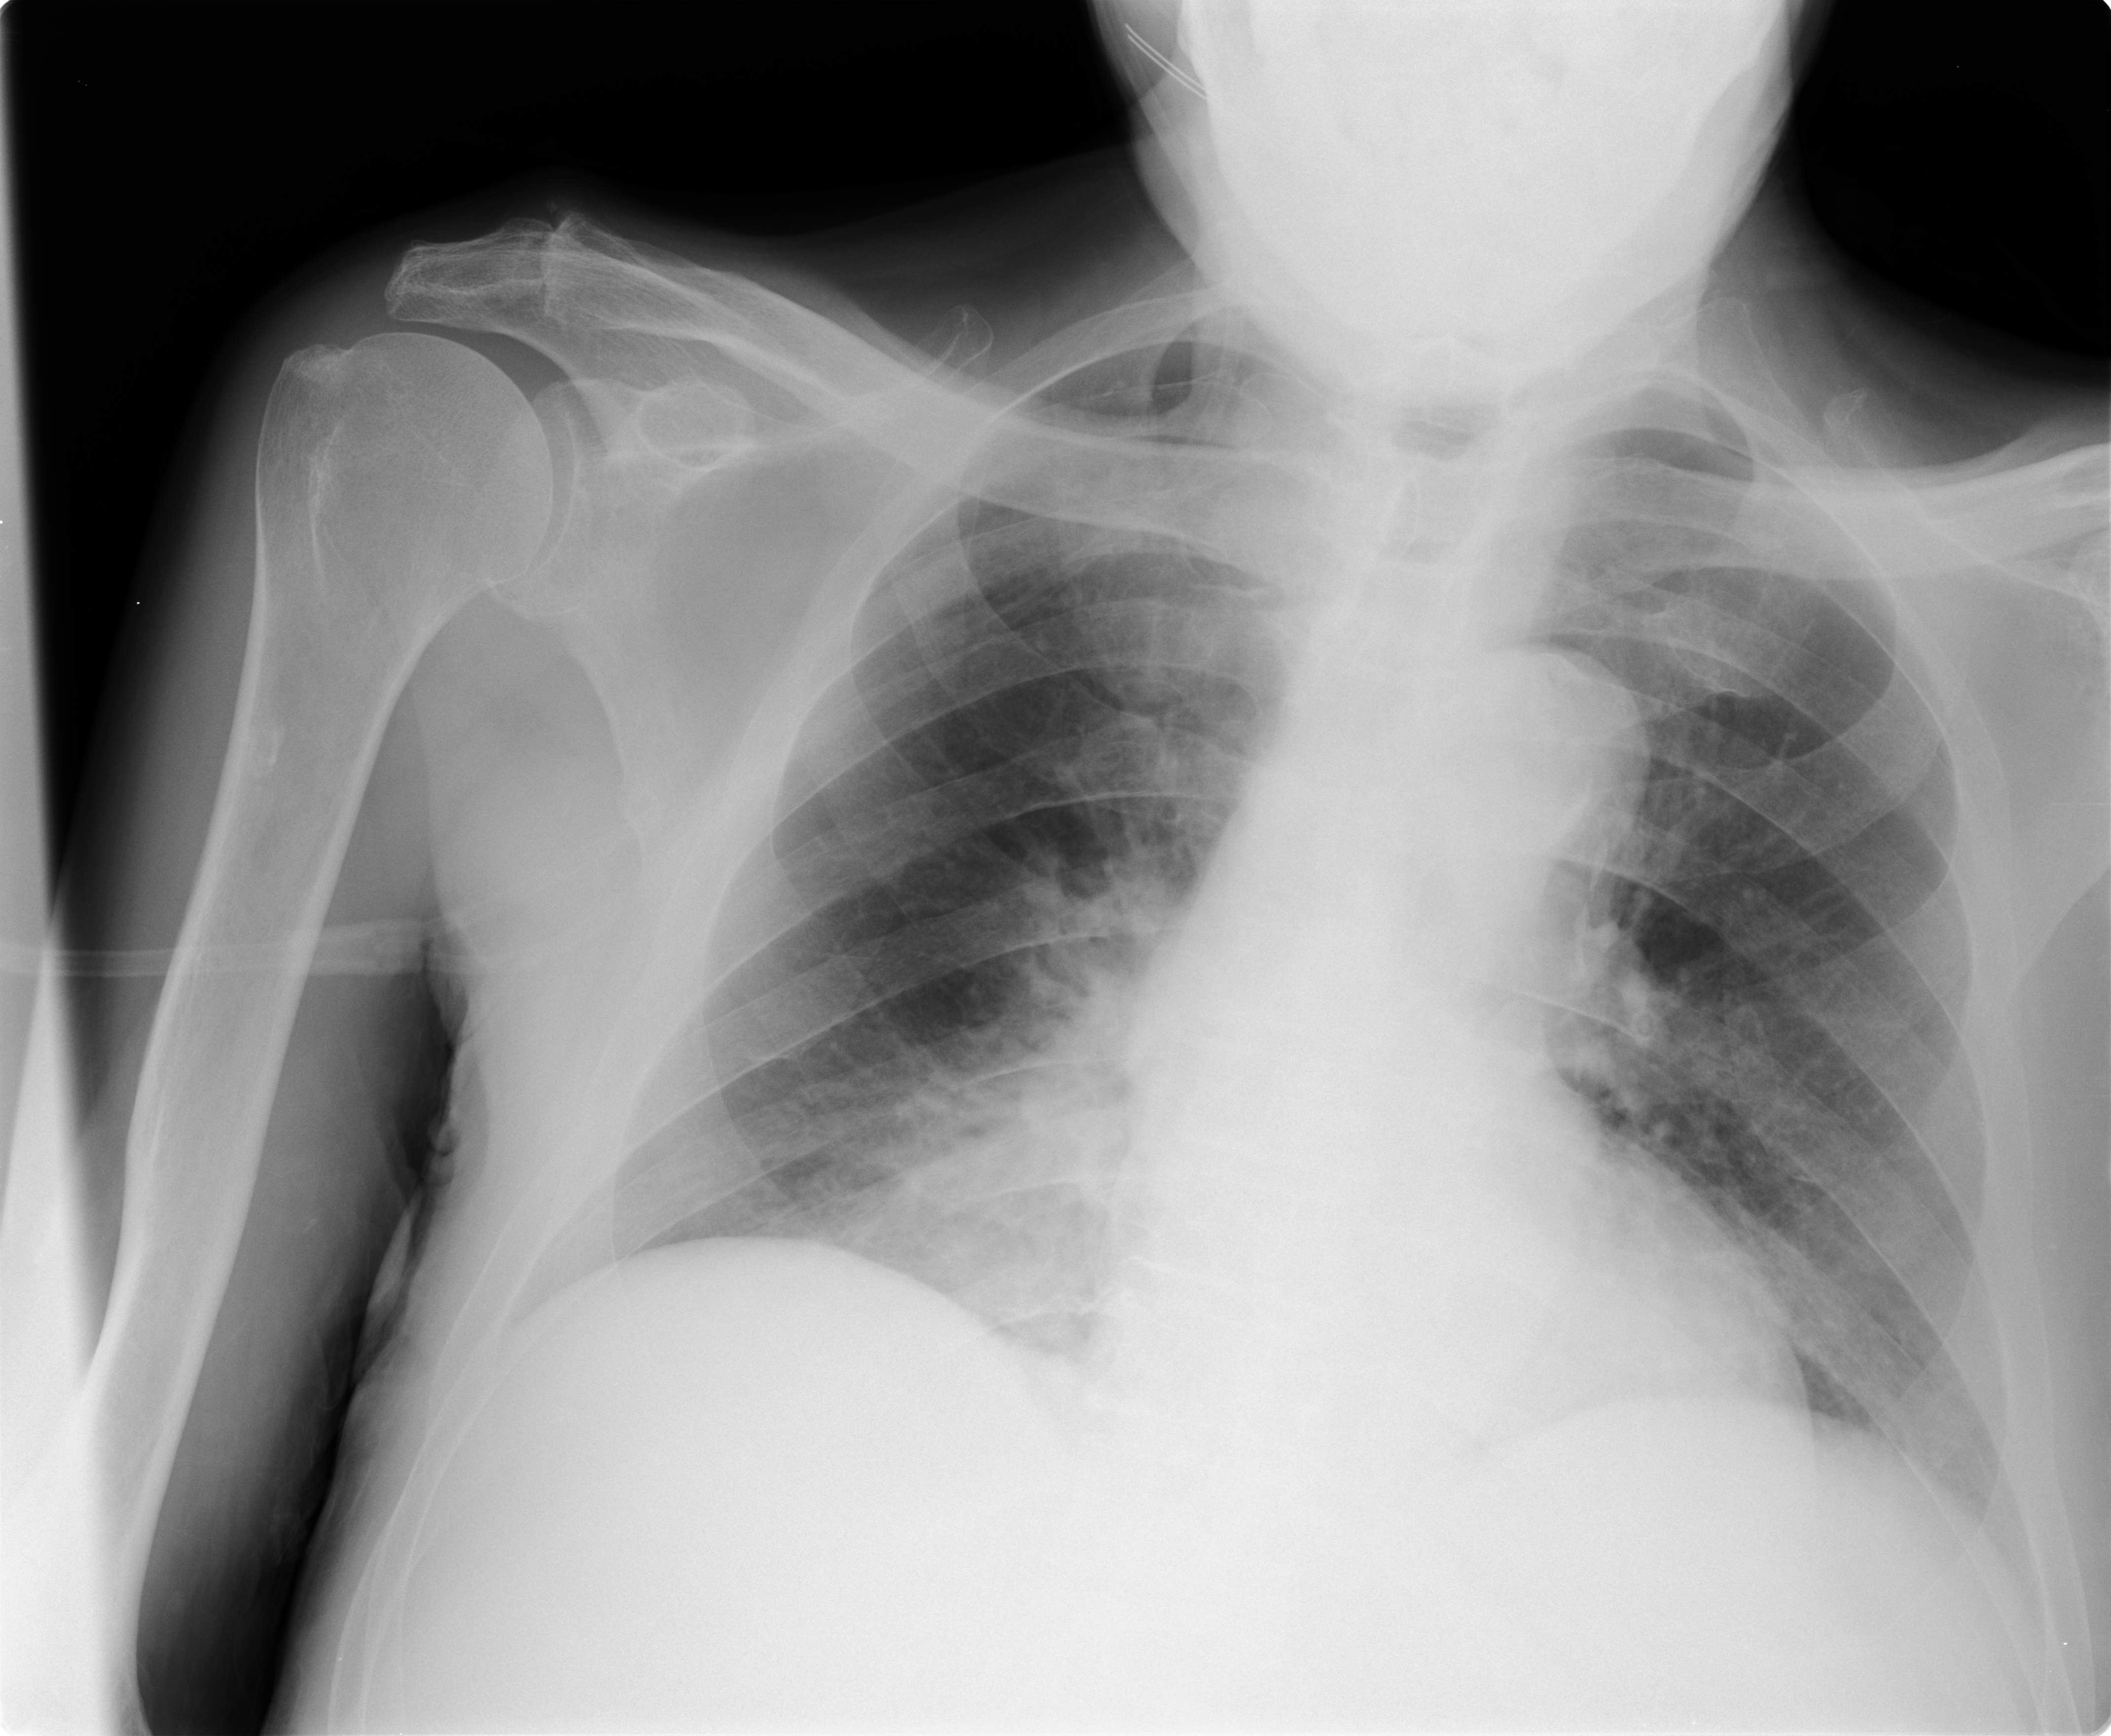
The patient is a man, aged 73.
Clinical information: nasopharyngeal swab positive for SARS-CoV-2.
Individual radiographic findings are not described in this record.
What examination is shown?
This is a radiograph of the chest.
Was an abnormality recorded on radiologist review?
Yes. On radiologist review, at least one radiological finding was present.